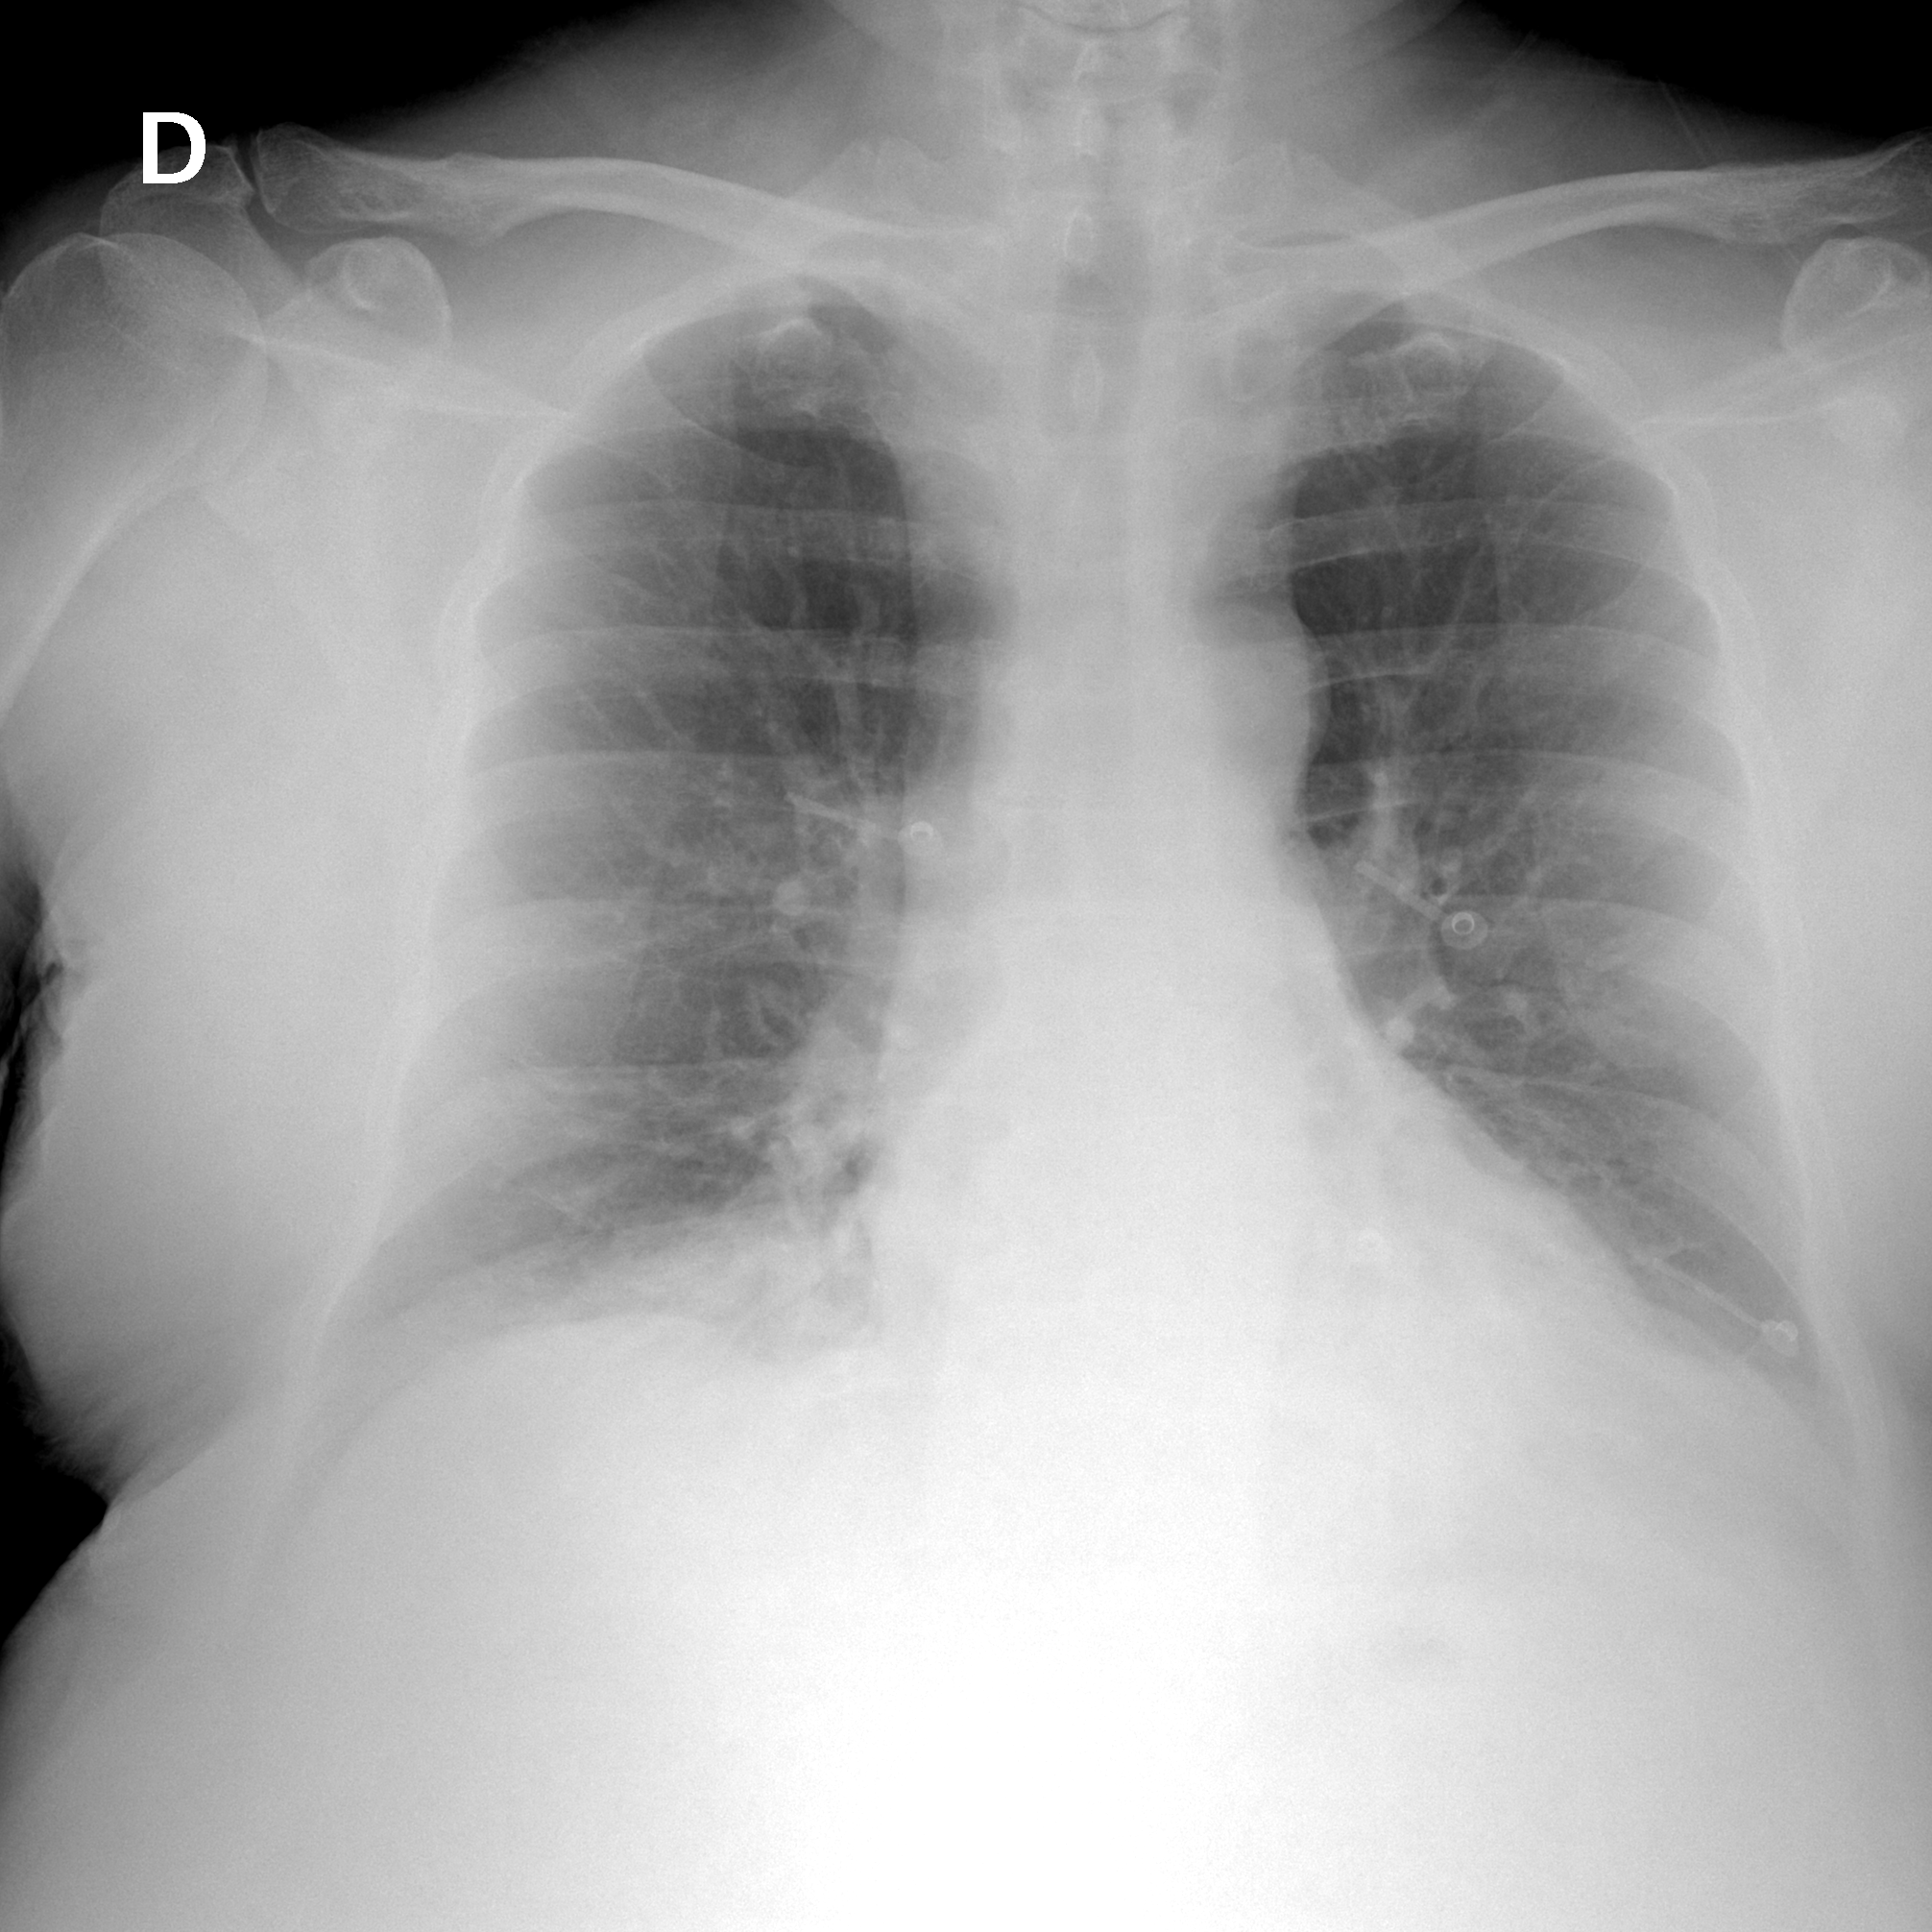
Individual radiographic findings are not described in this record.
Examination: CXR
Projection: AP
COVID-19 swab: positive